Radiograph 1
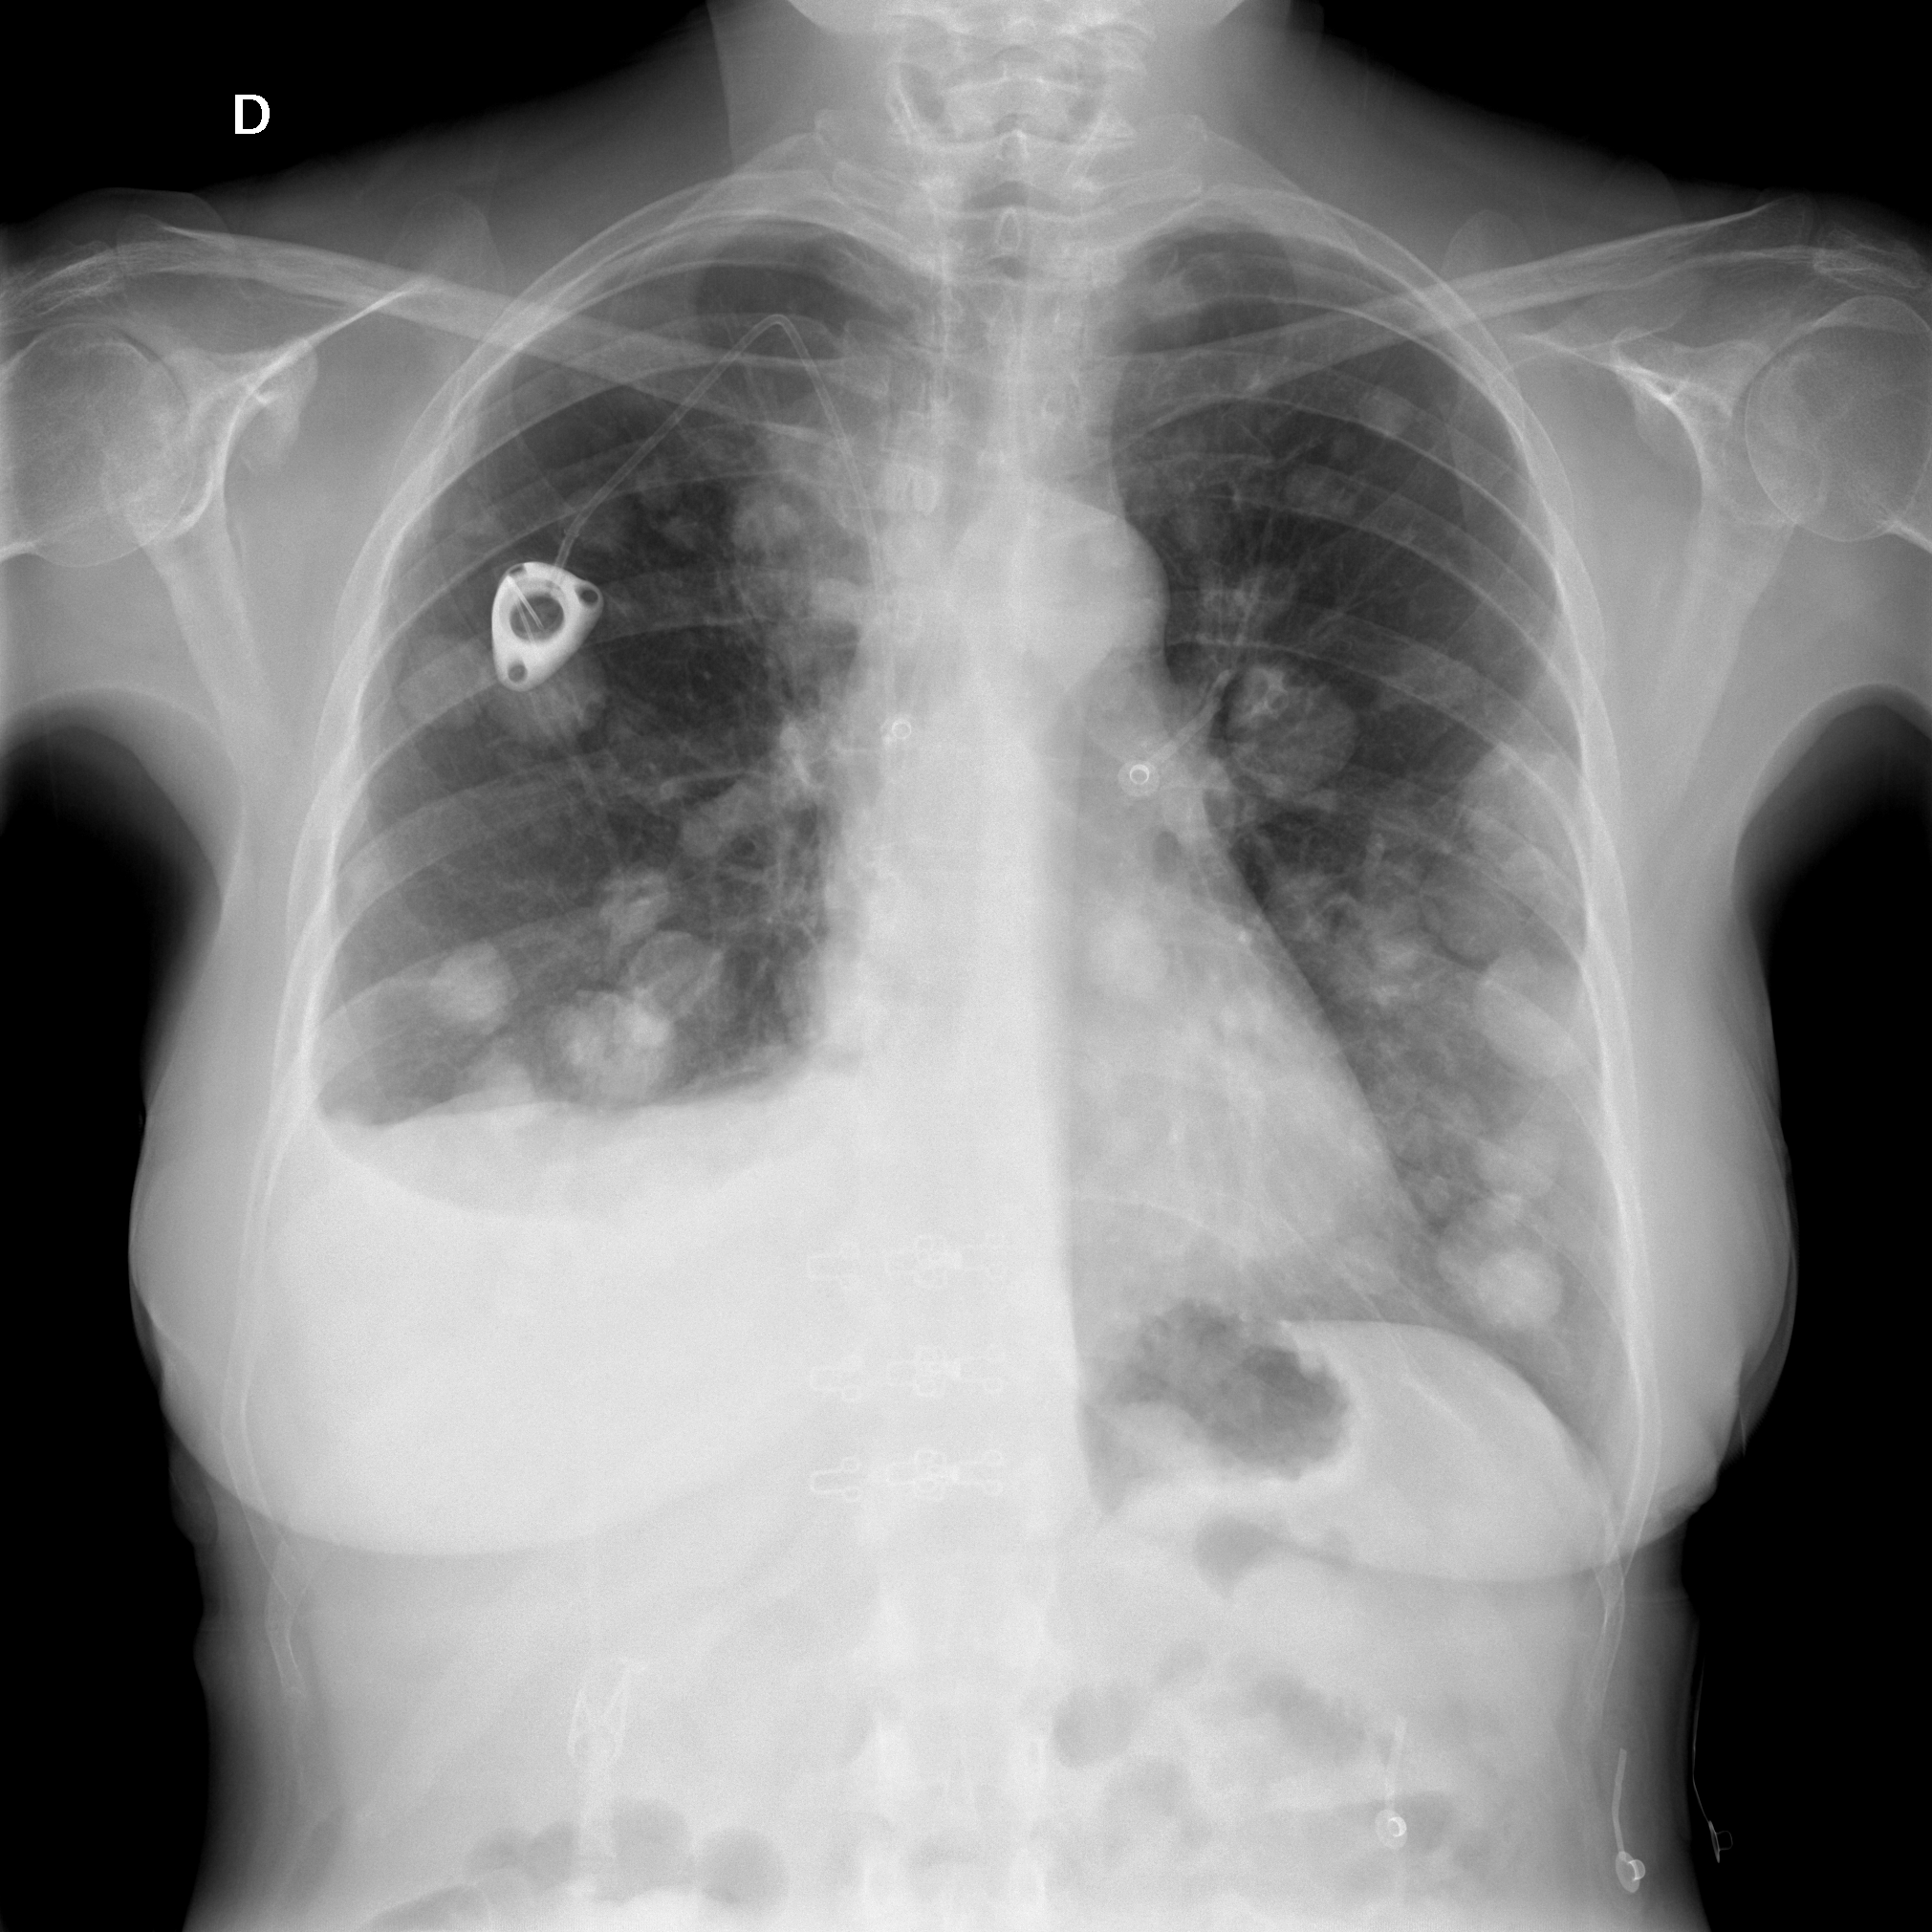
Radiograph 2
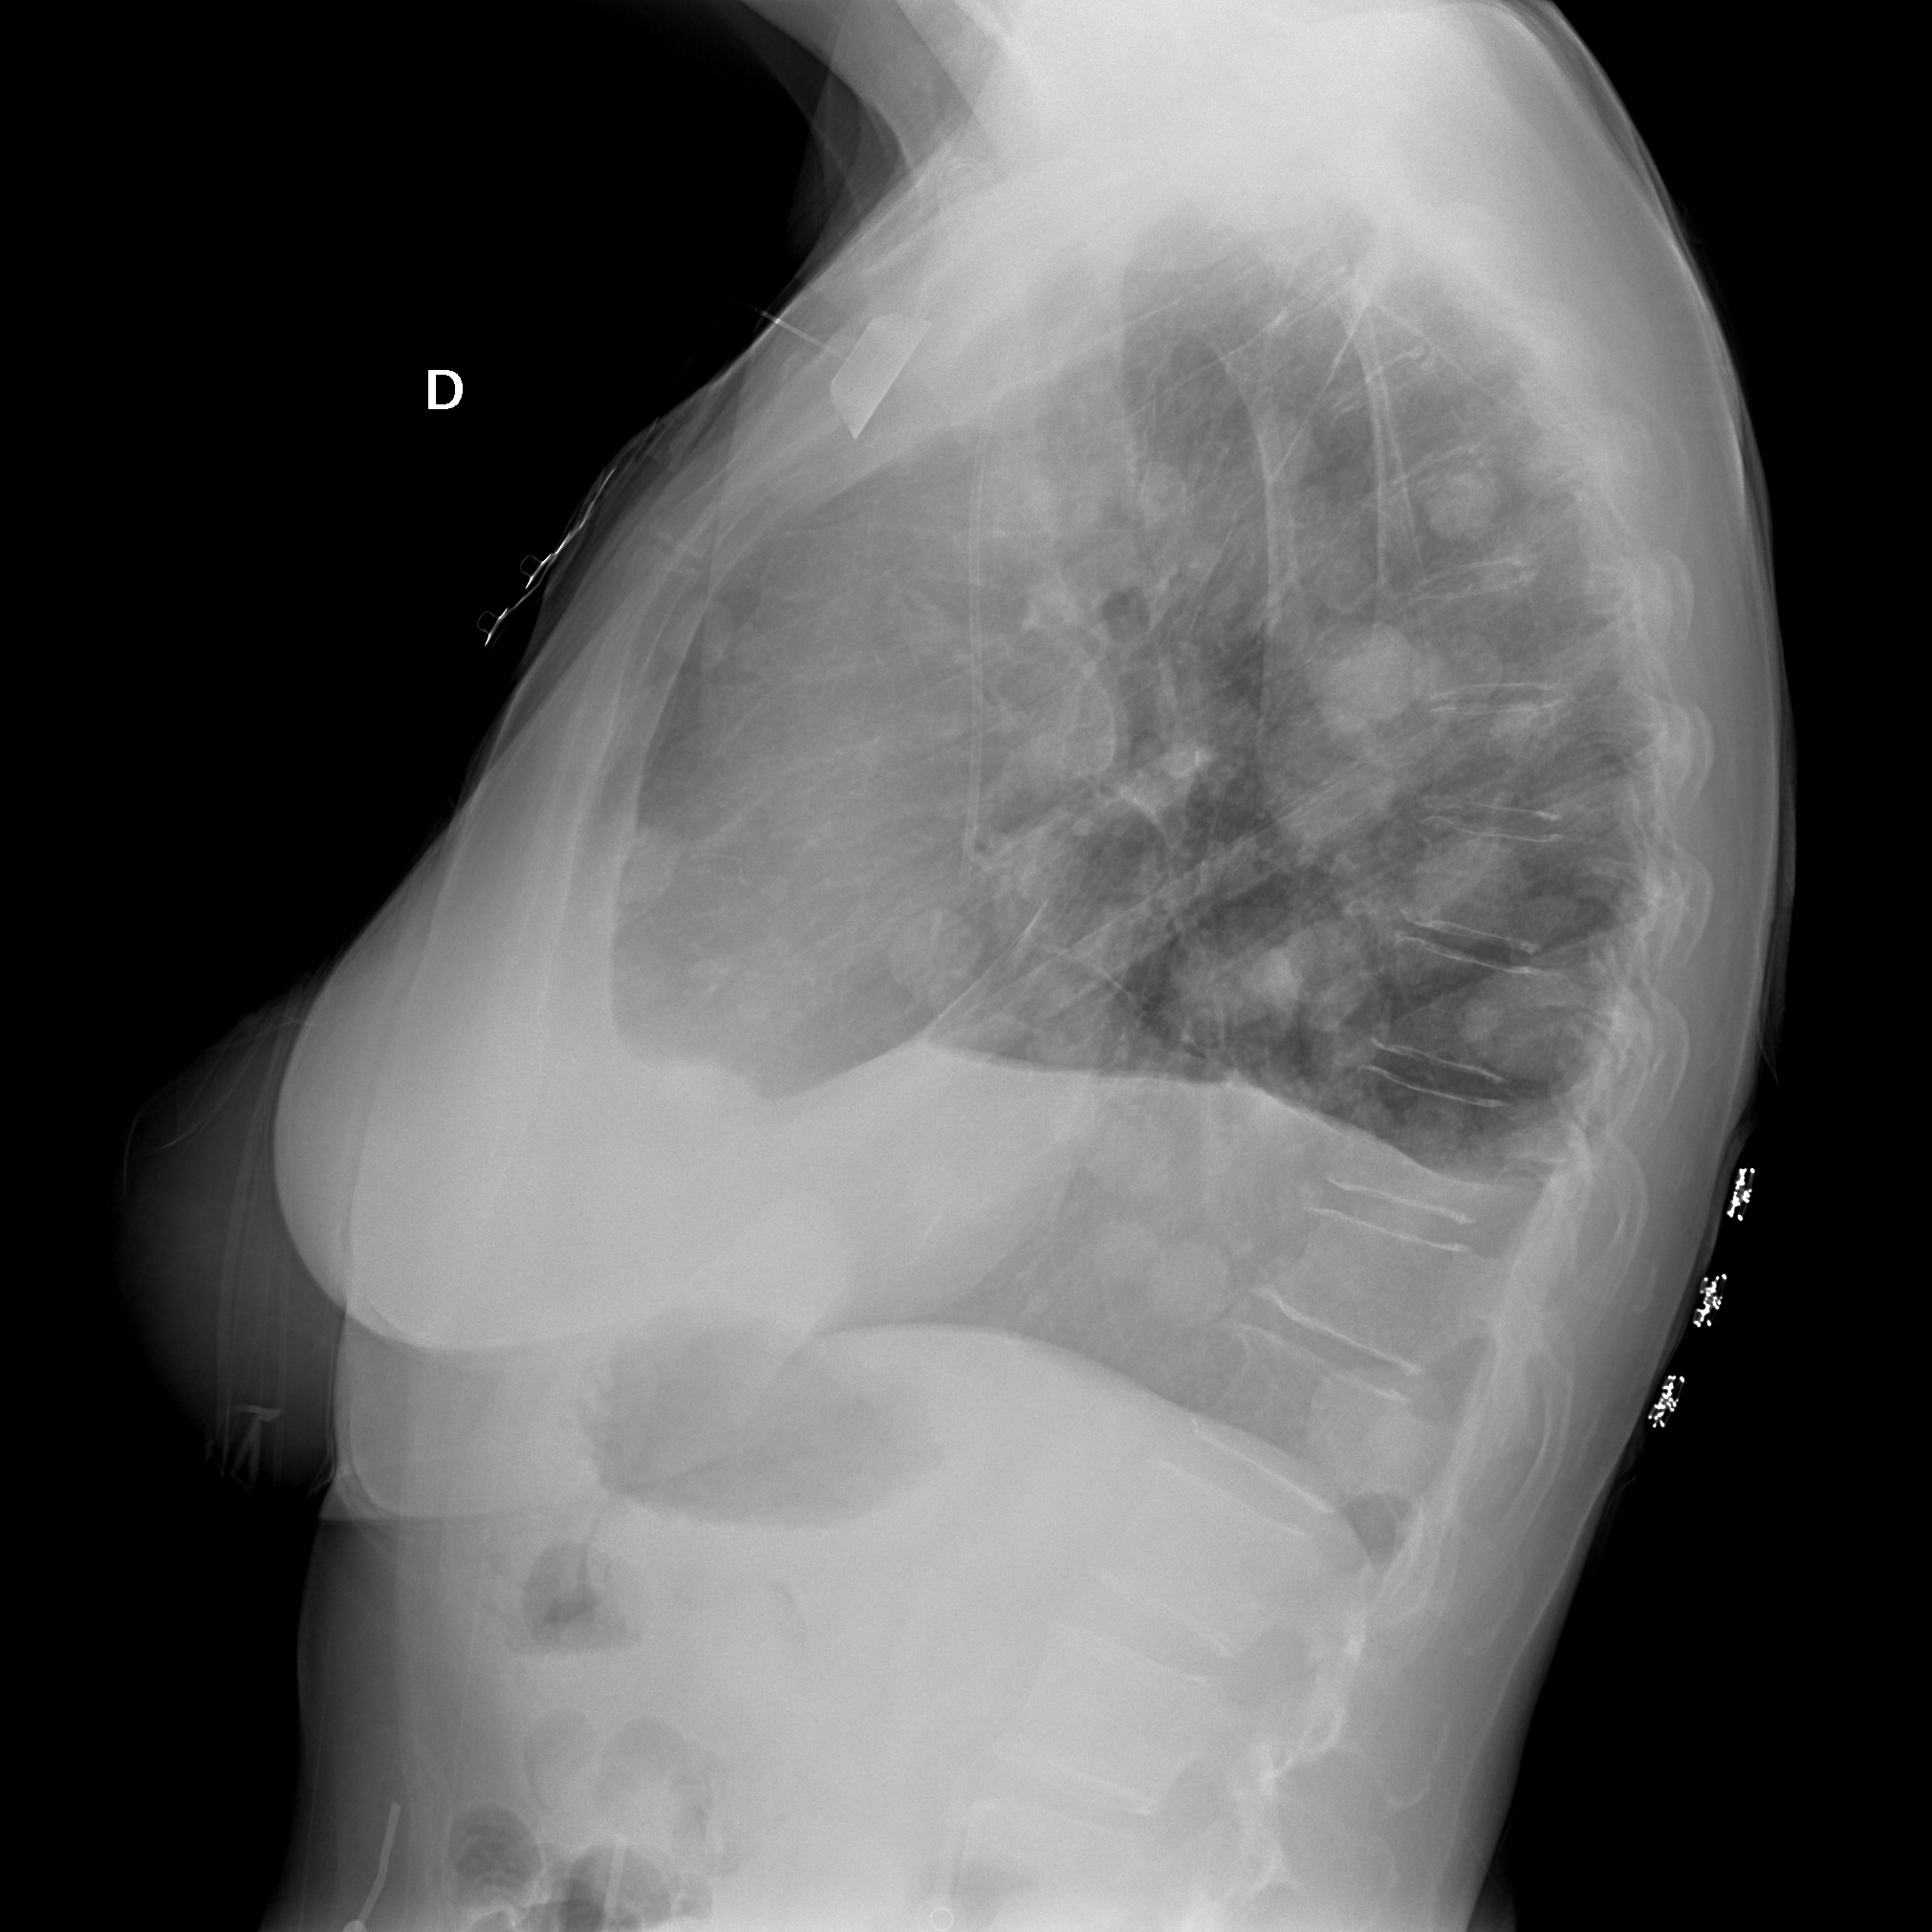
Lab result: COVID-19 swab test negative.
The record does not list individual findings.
Chest radiographs from one examination: PA (Radiograph 1), lateral (Radiograph 2).
A radiological abnormality was recorded.